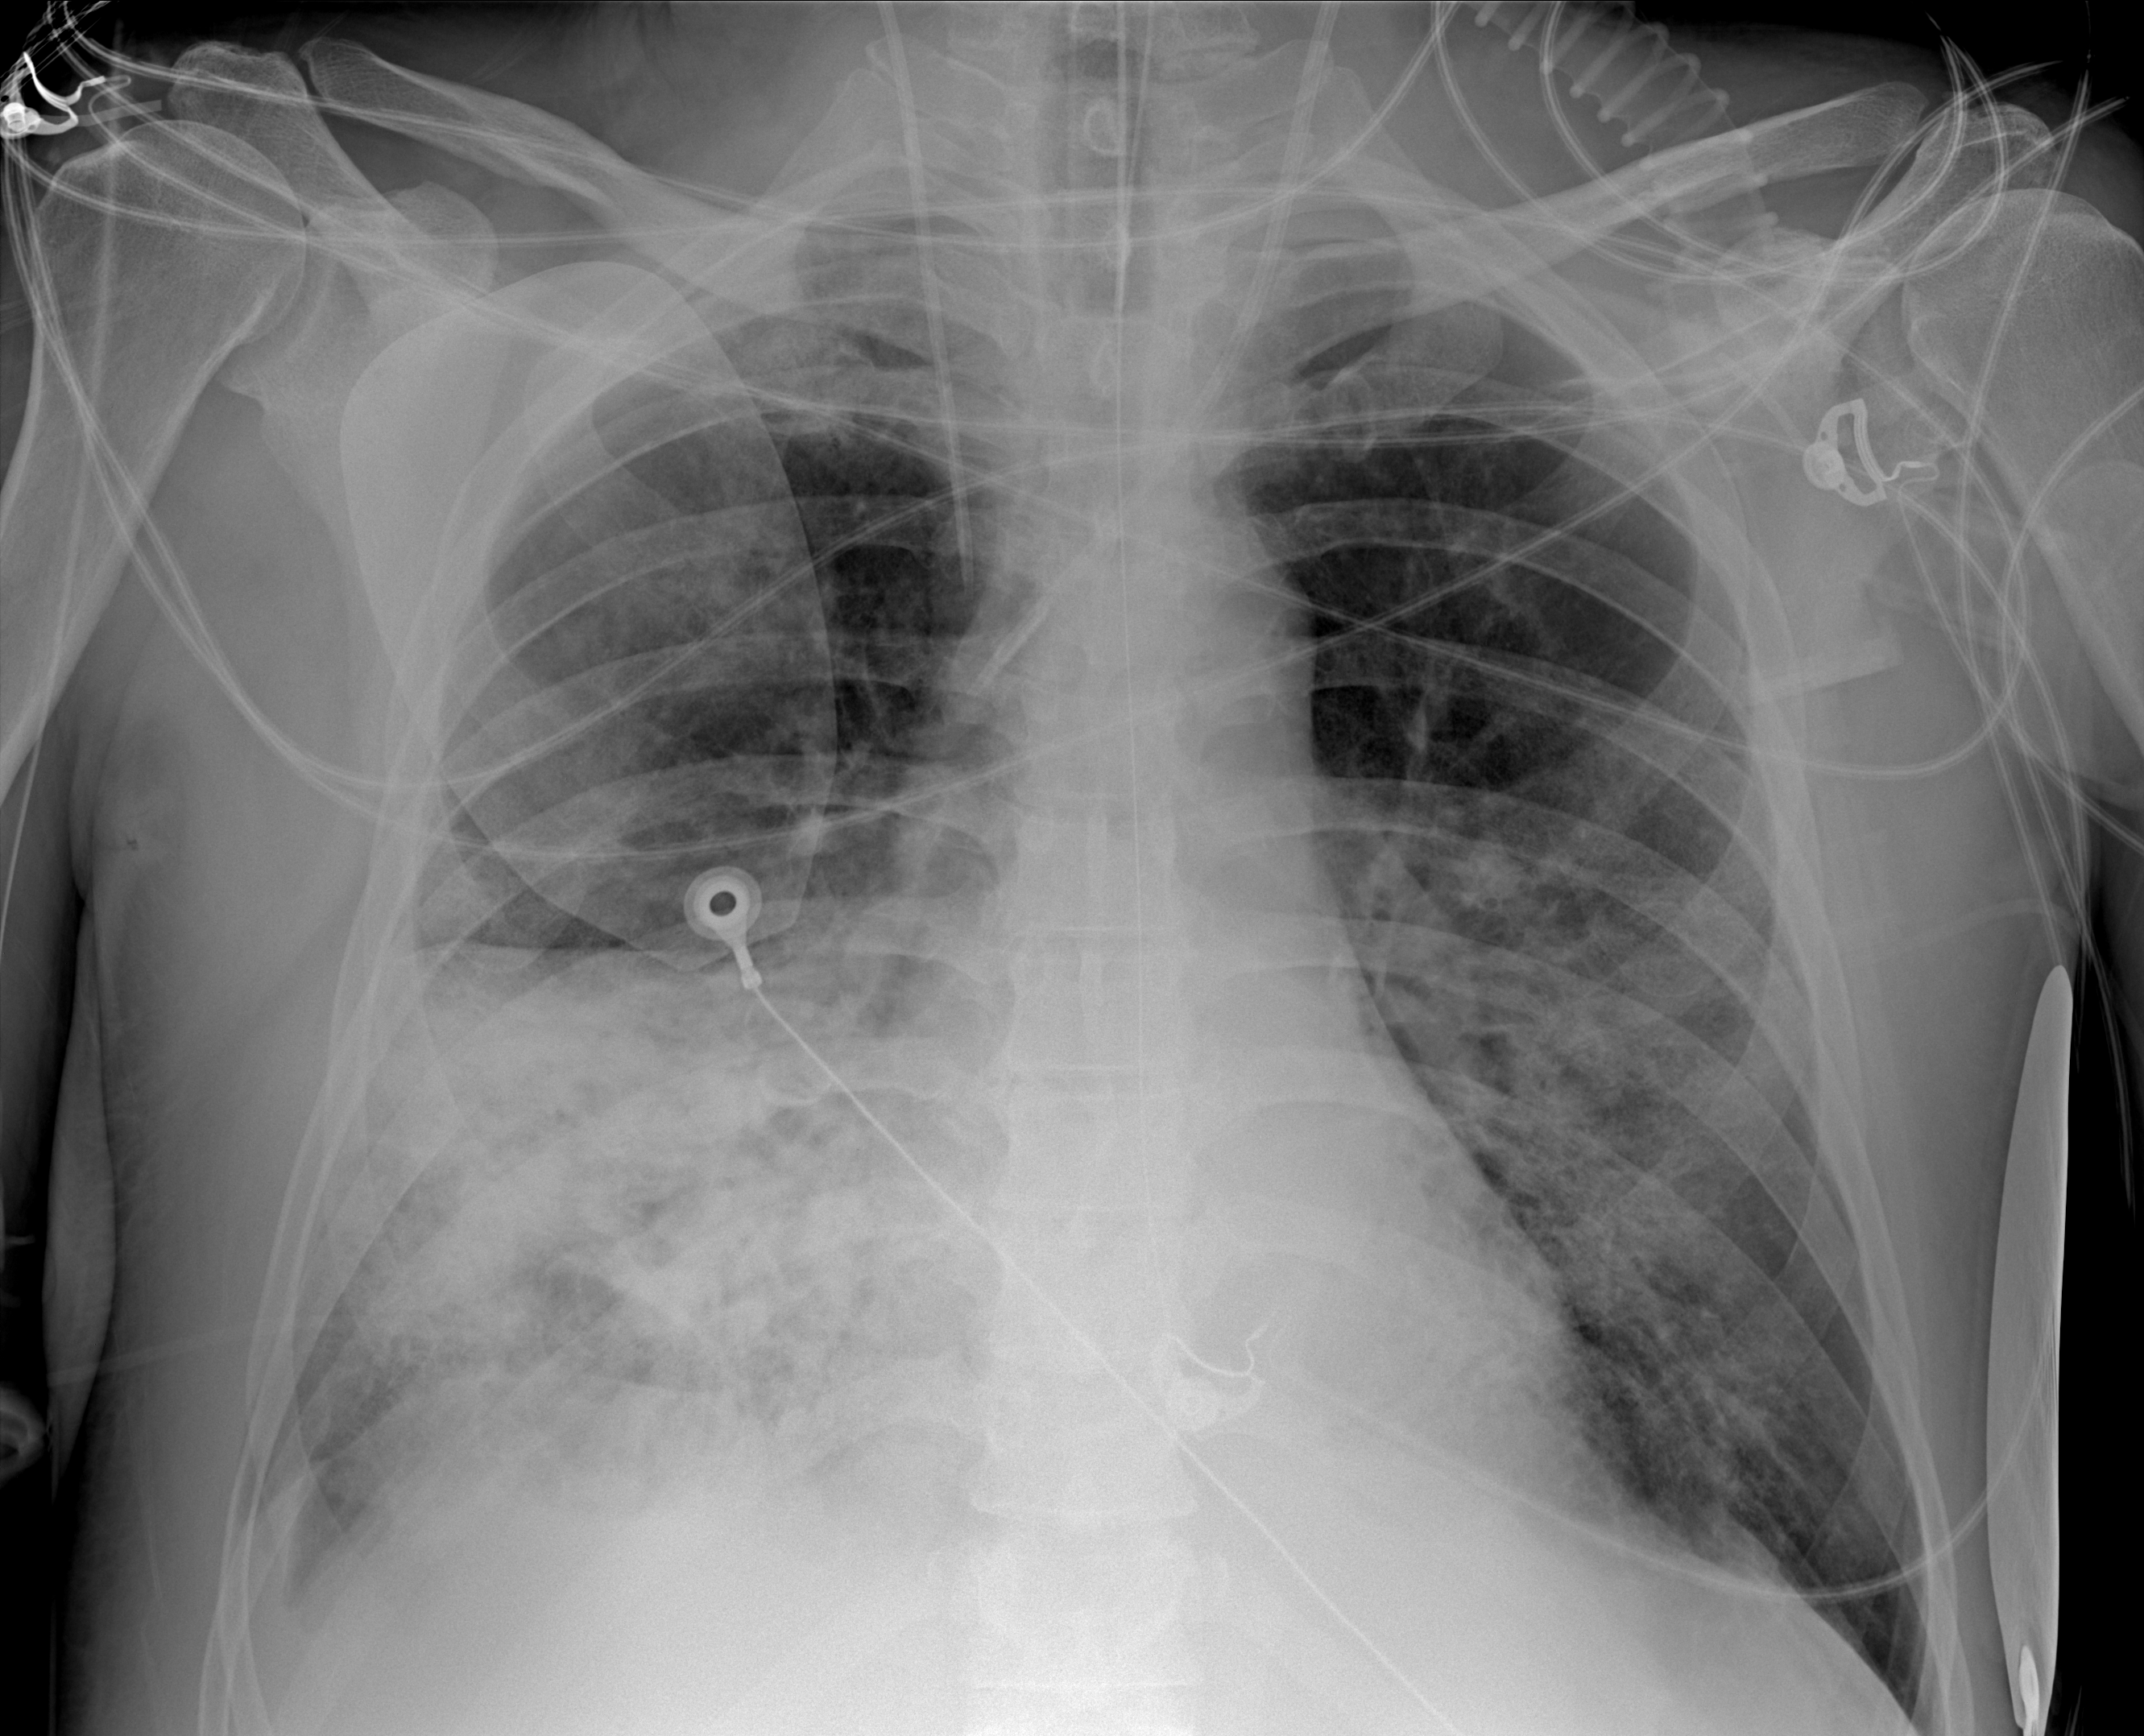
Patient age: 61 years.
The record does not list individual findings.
Study: chest radiograph
View: AP
Patient sex: male
SARS-CoV-2 swab result: positive
Radiologists' label: abnormal finding present